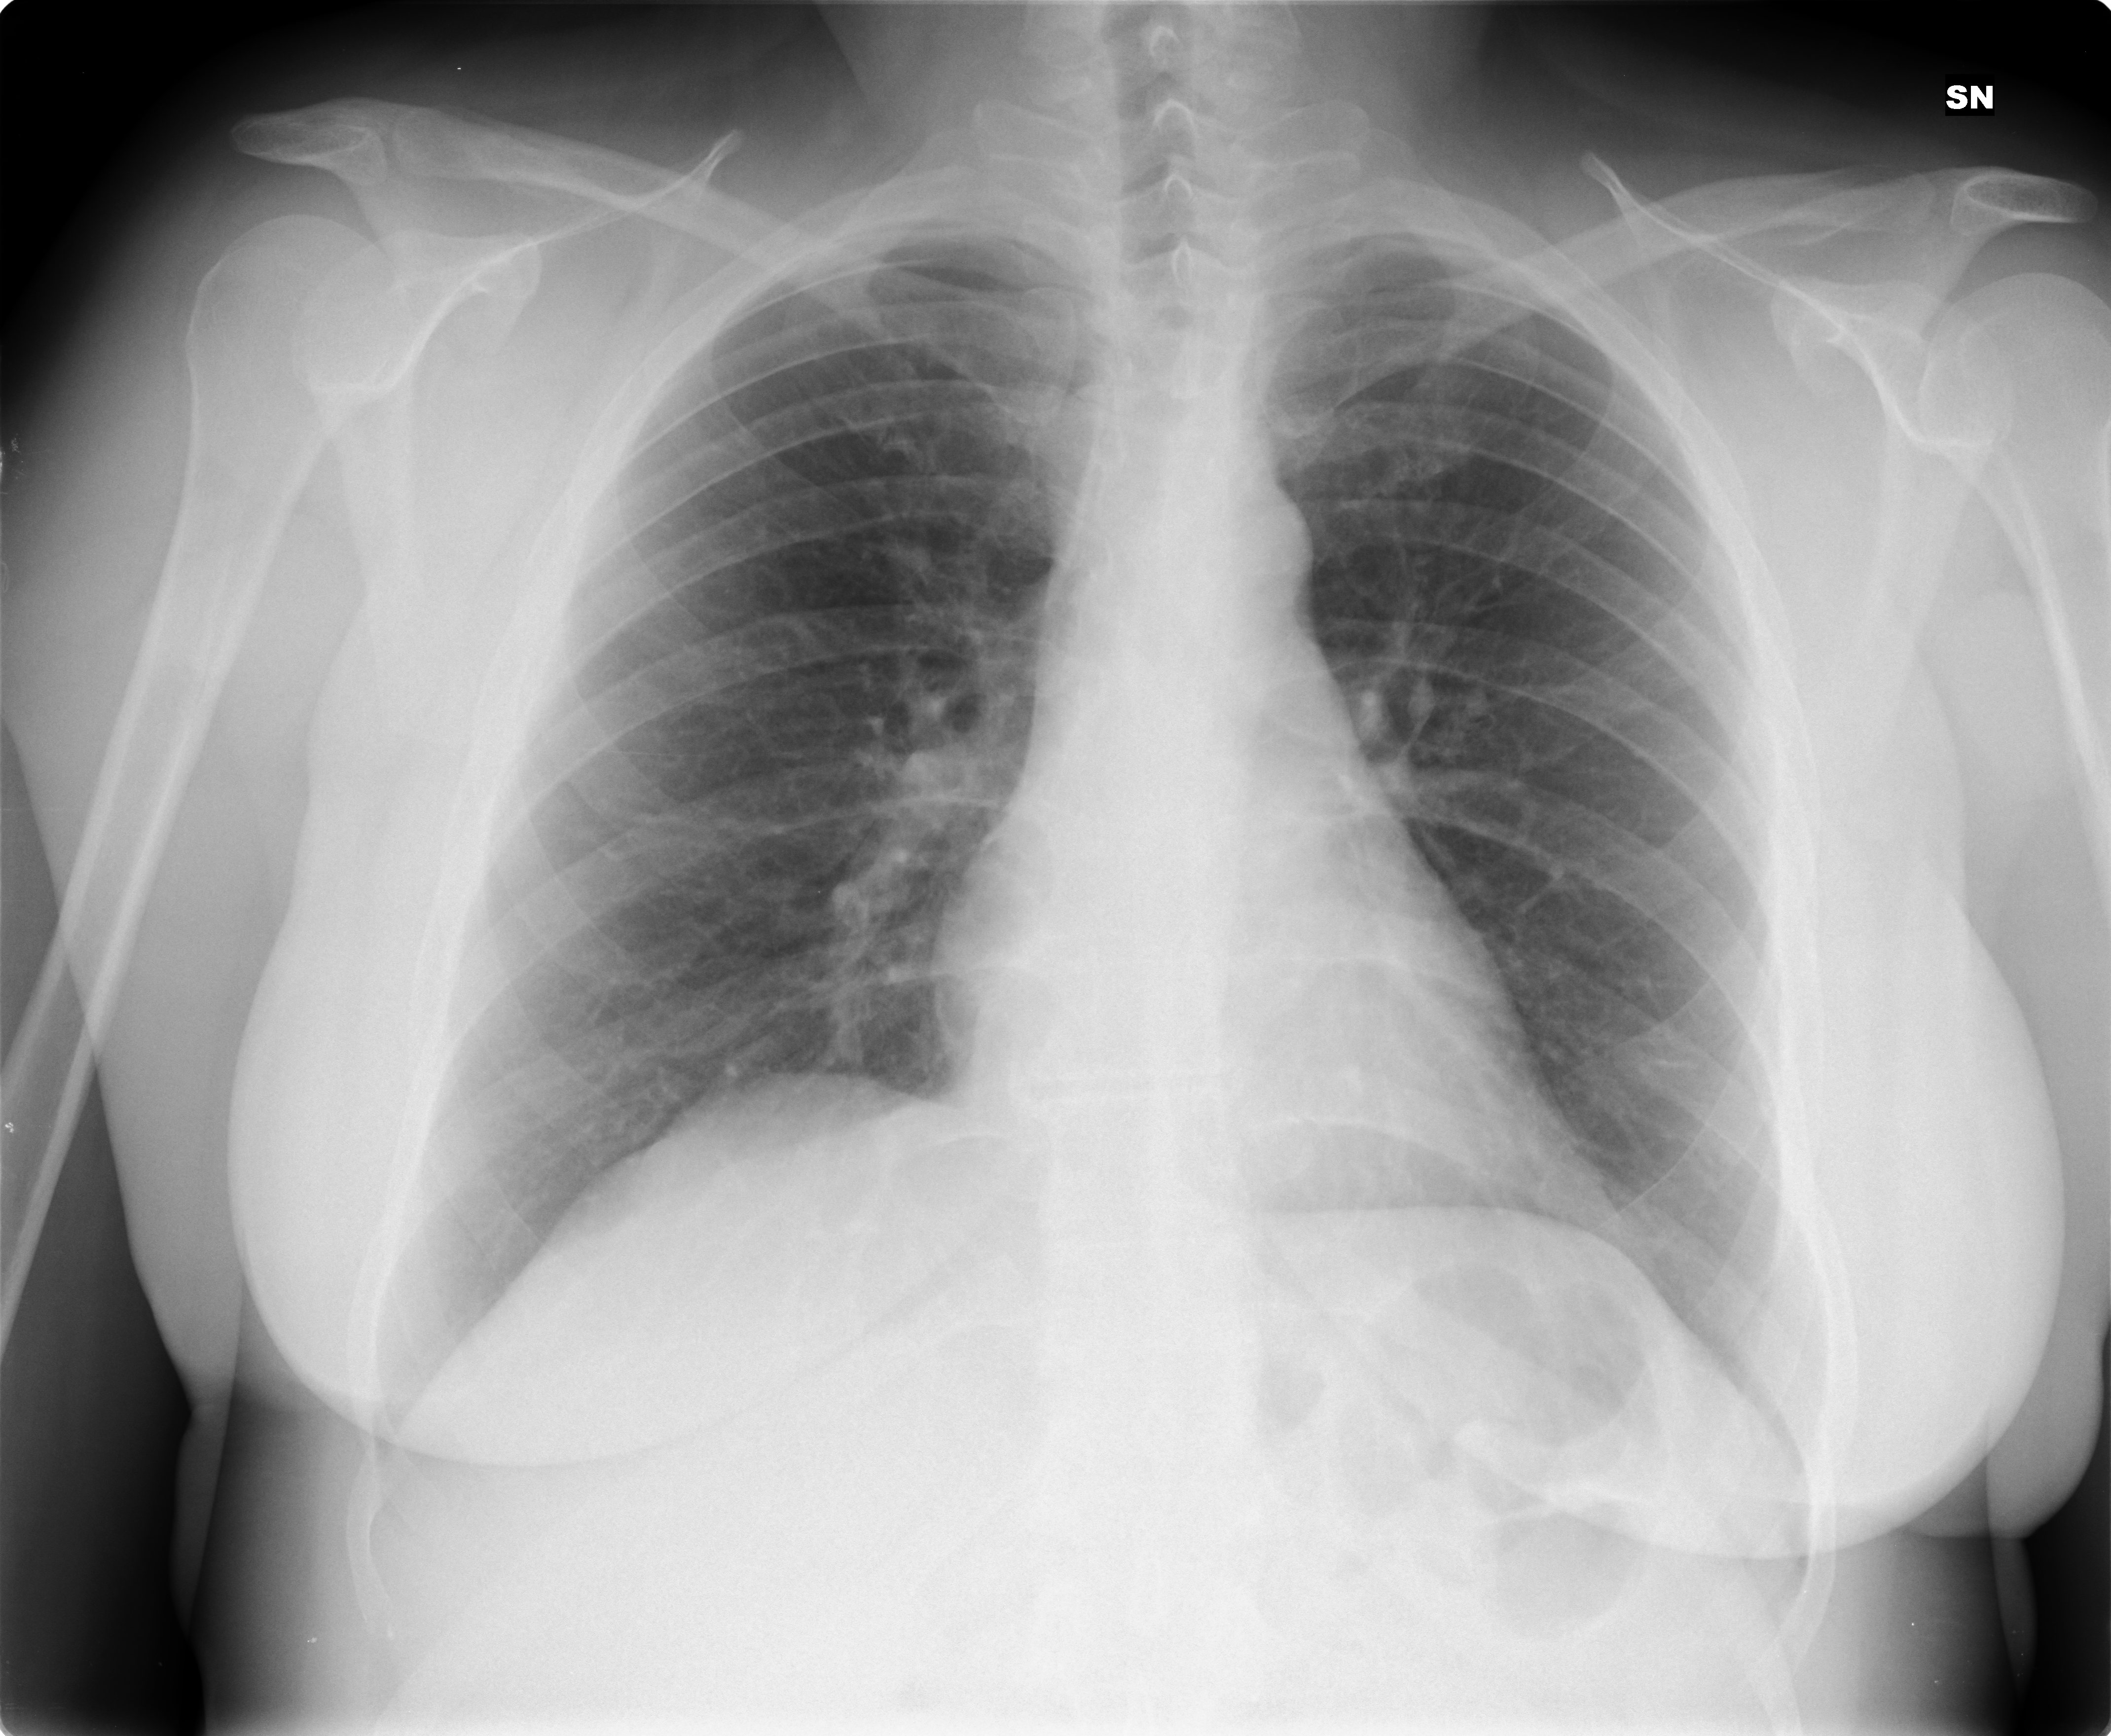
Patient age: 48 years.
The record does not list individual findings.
Examination: CXR
Sex: female
COVID-19 swab: negative (virus not detected)
Radiologist review: no apparent lung abnormality